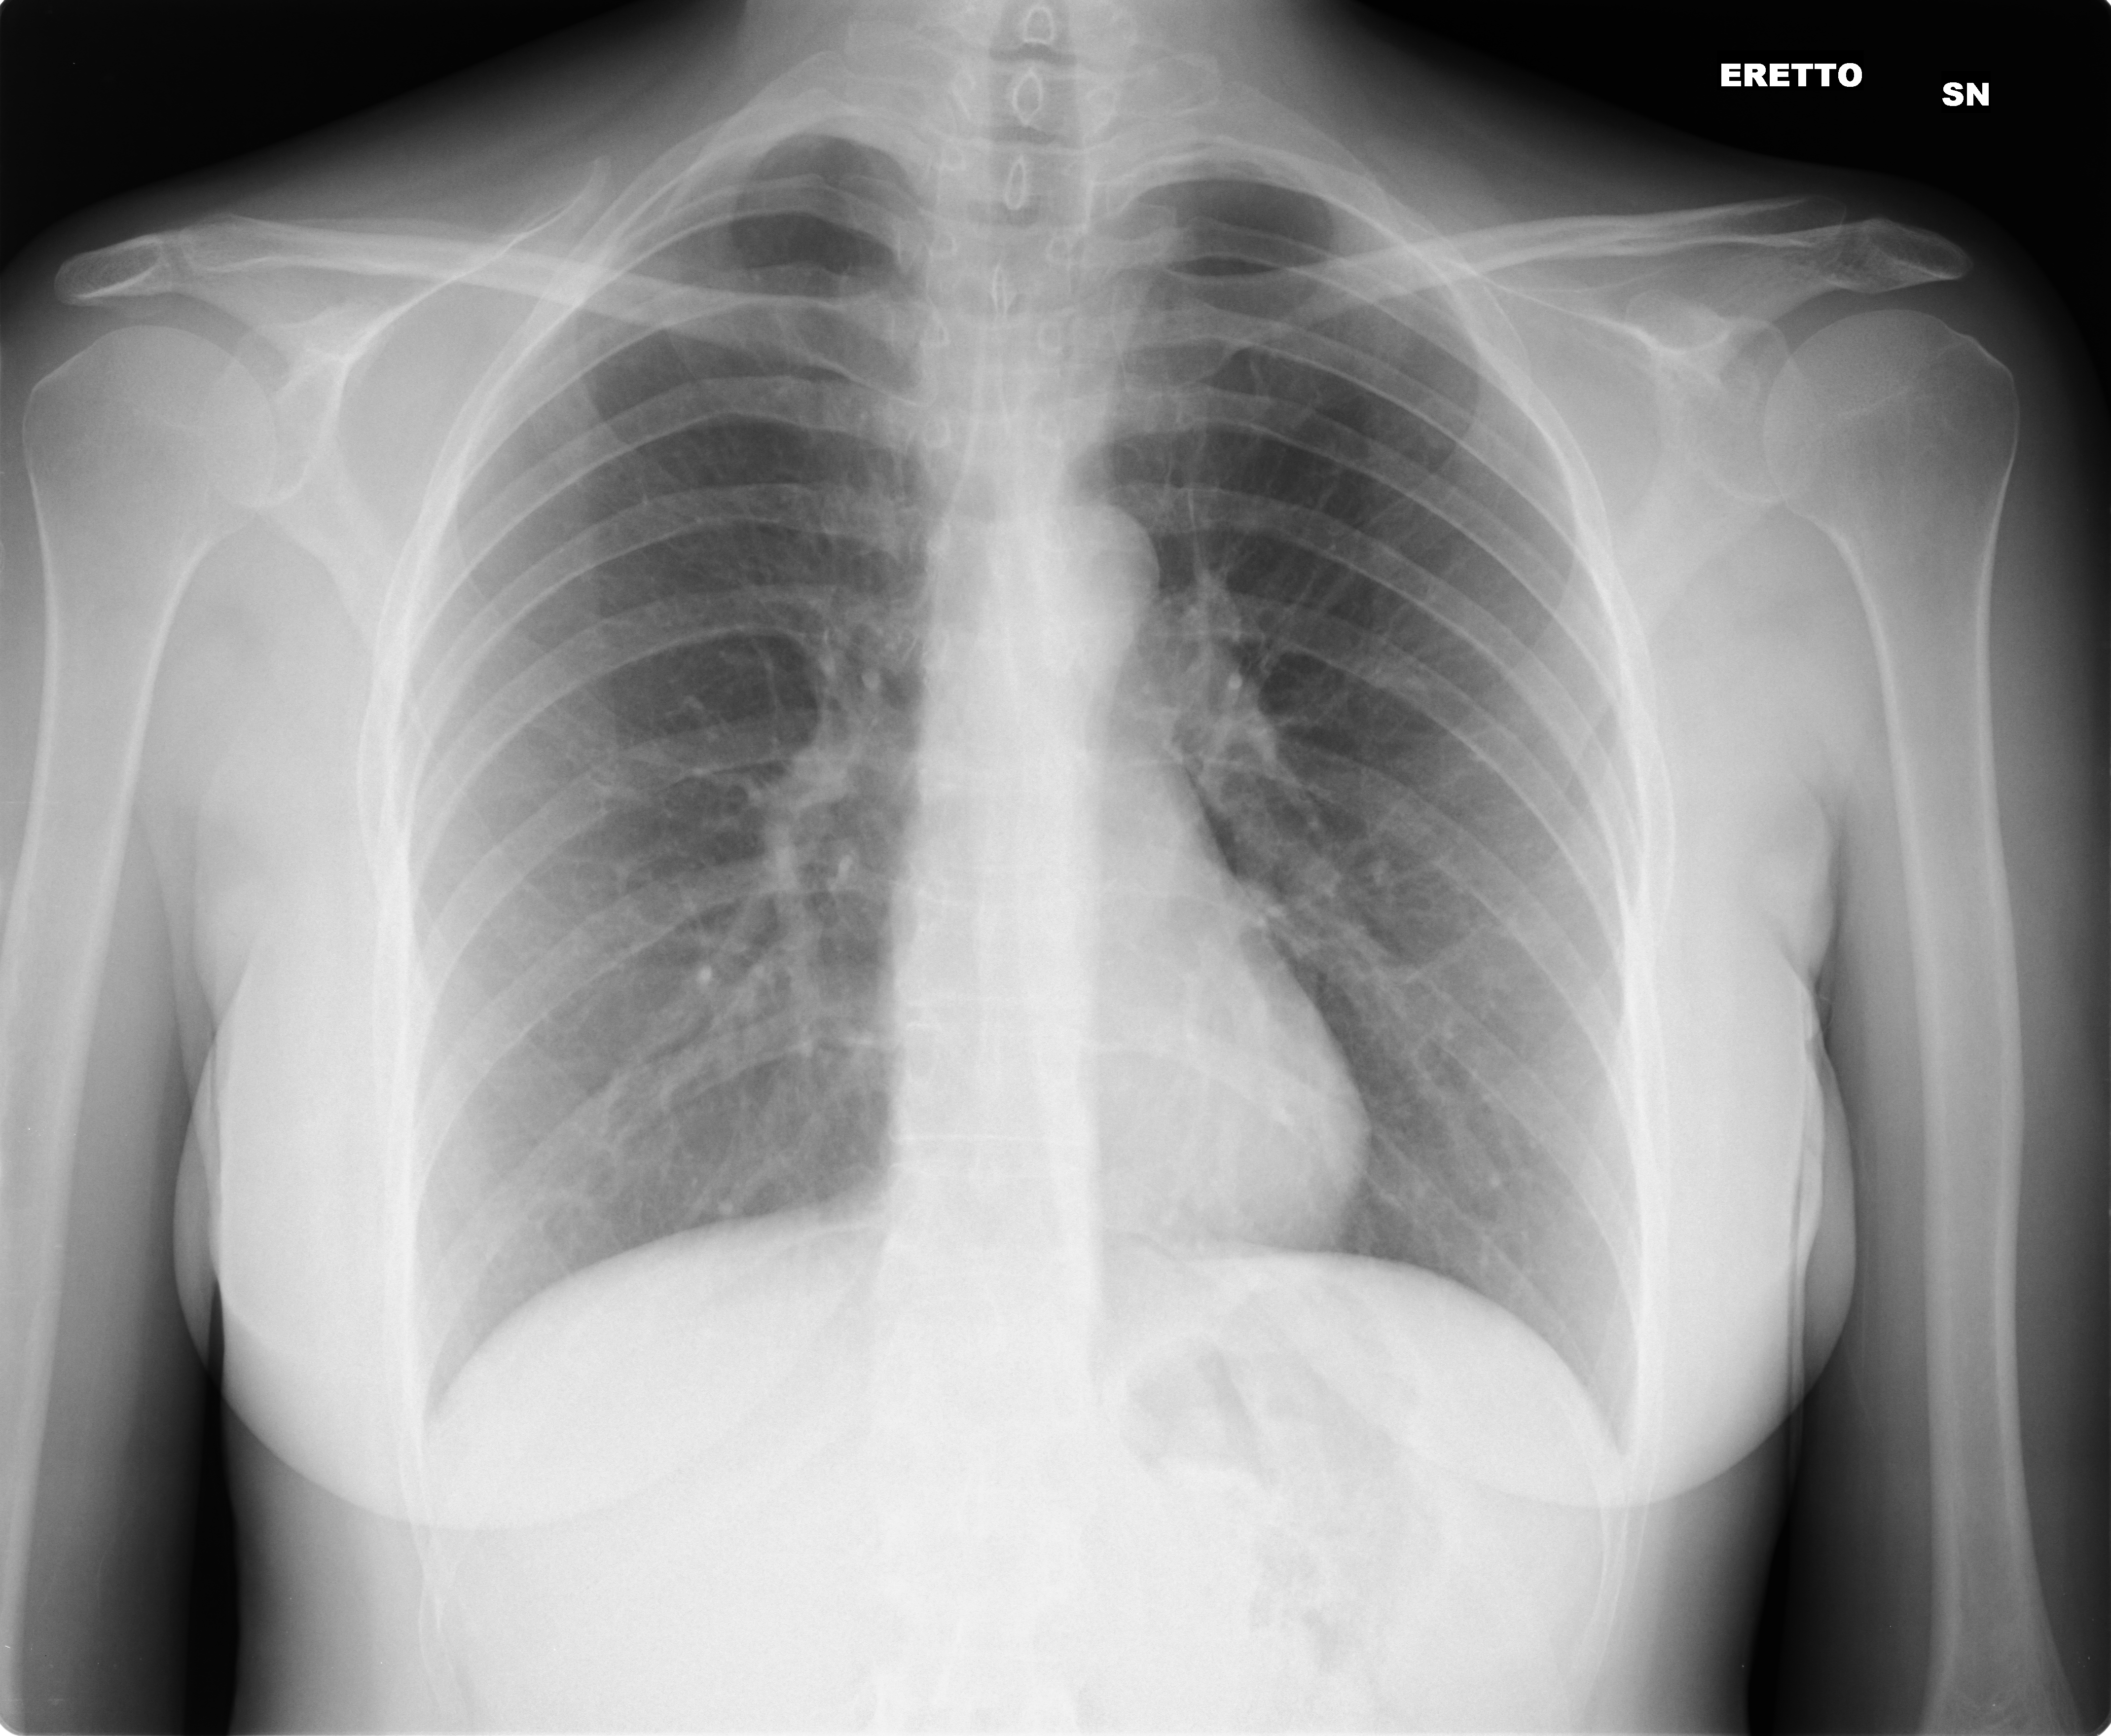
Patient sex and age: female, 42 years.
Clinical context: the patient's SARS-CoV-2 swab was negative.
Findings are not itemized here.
This is a radiograph of the chest.
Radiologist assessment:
No apparent lung pathology.